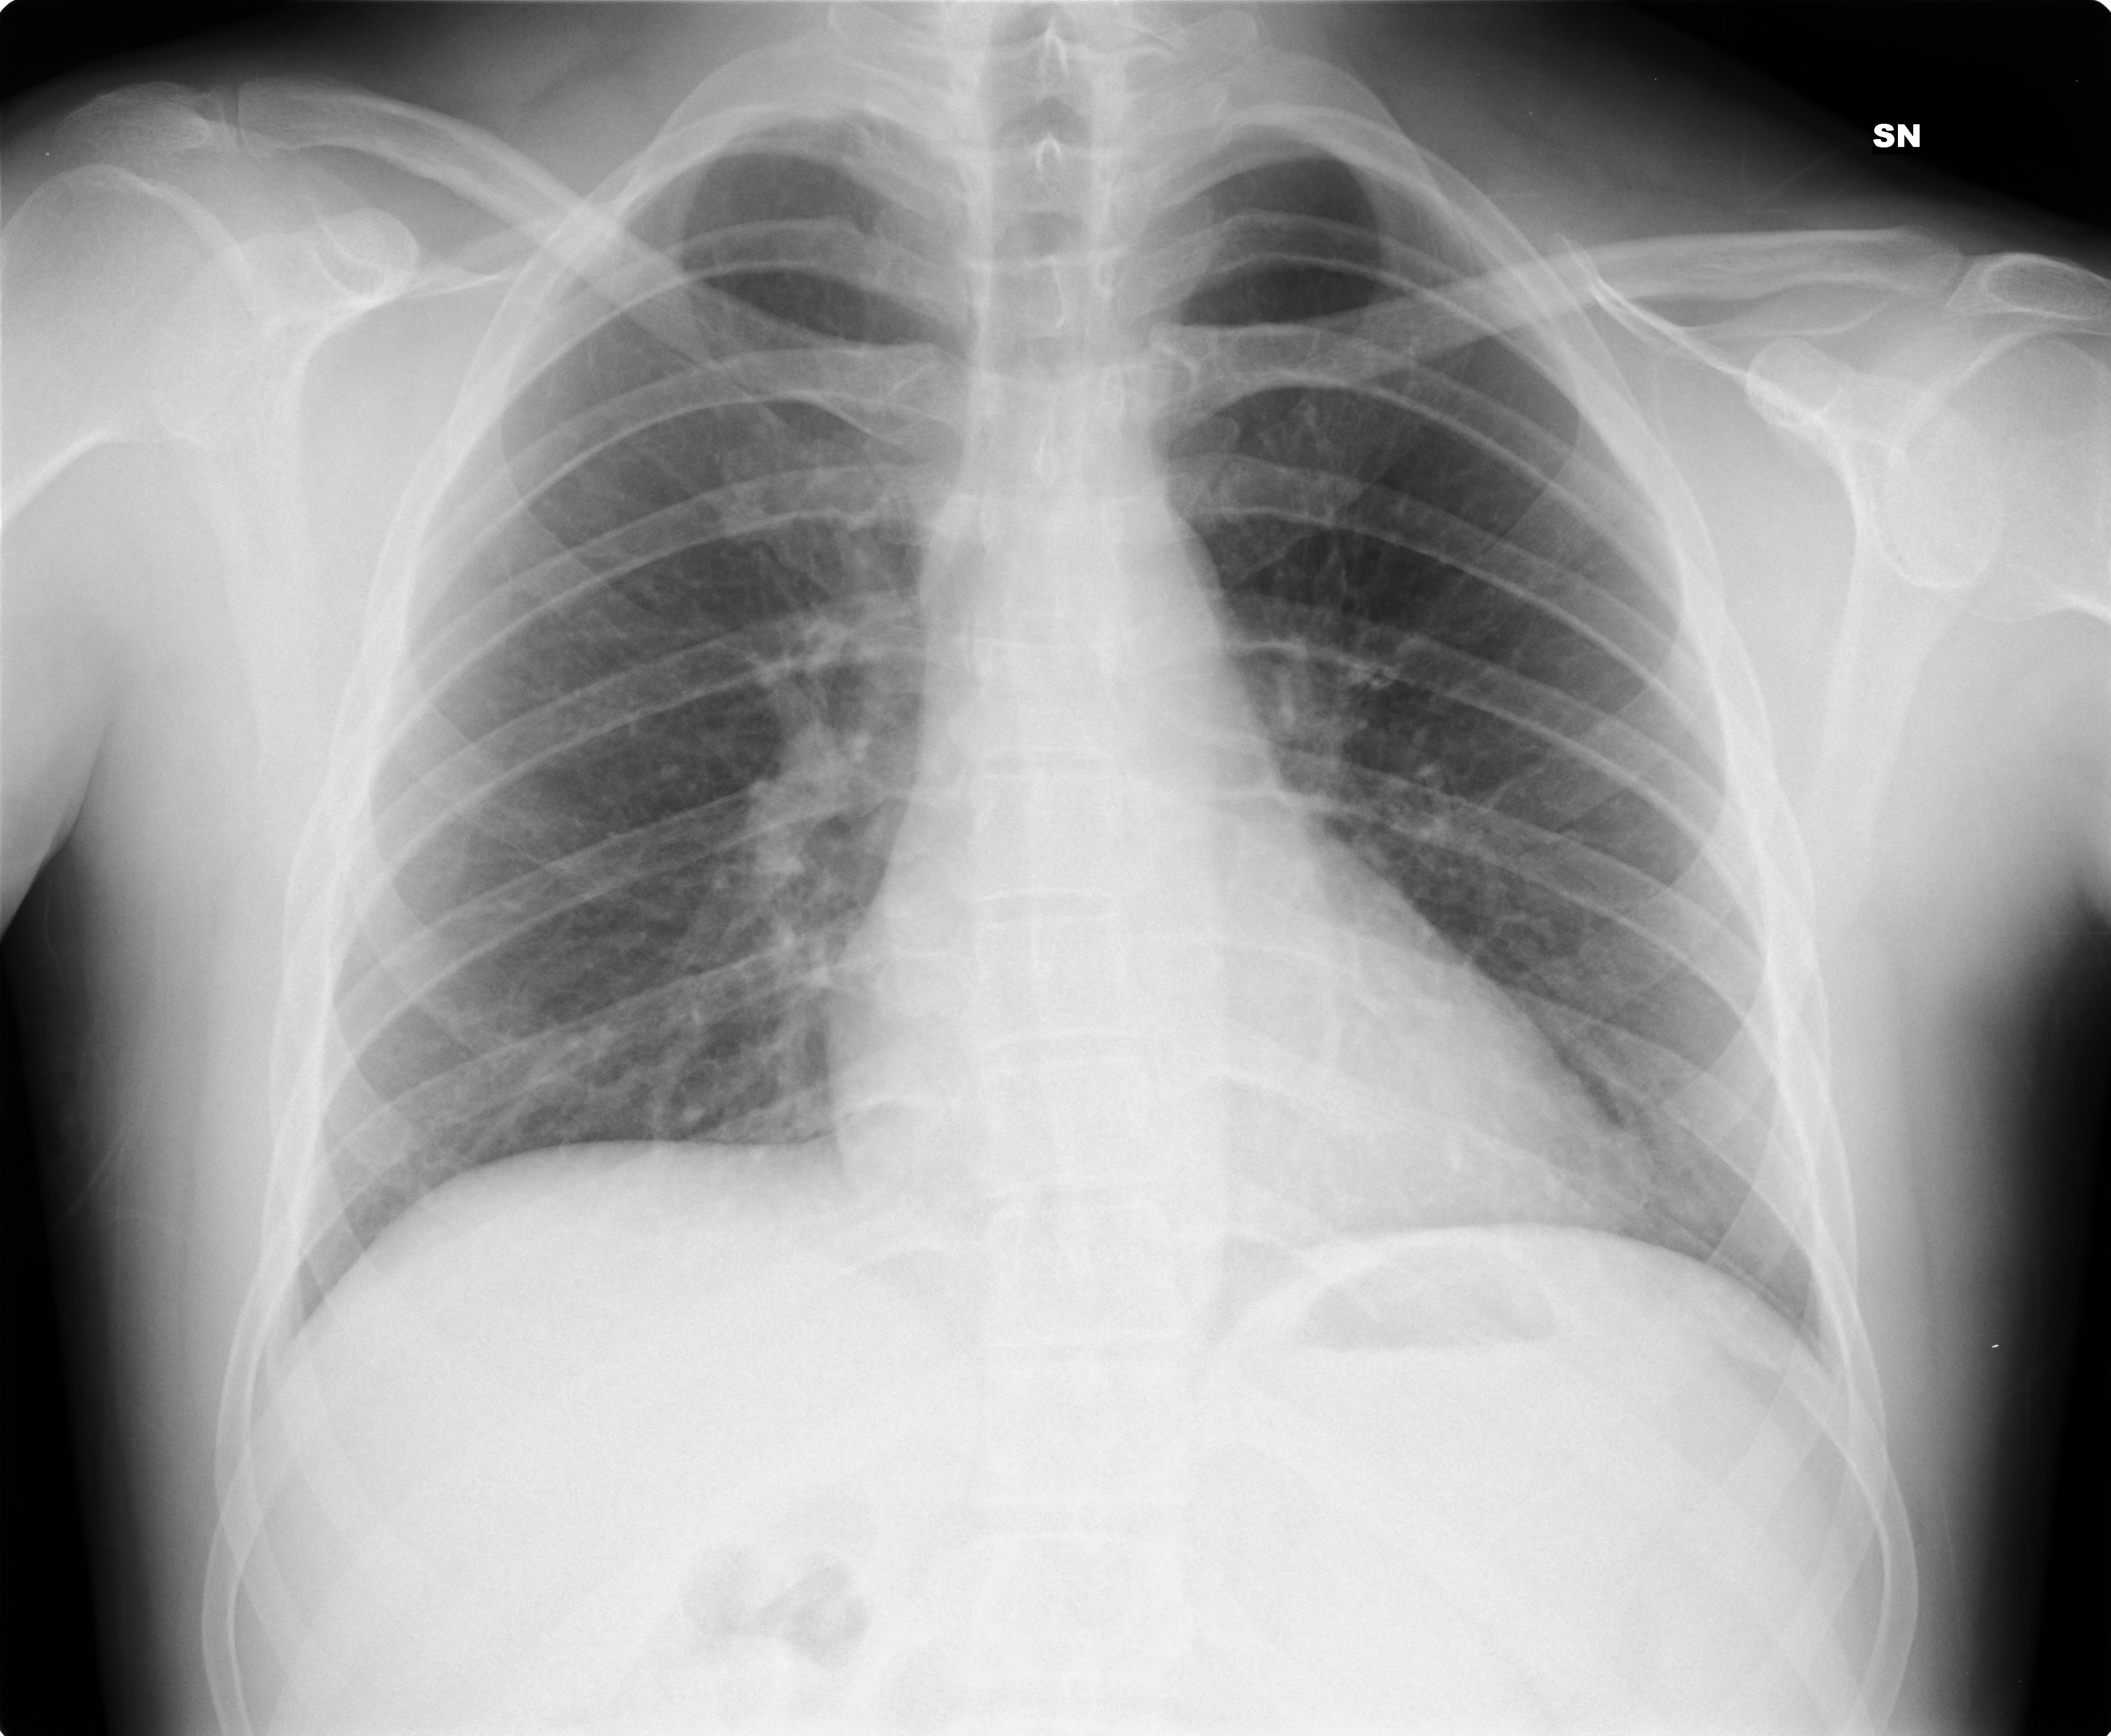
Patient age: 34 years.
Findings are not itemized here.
Chest X-ray (CXR).
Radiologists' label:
No apparent lung finding recorded.
COVID-19 swab result:
Positive.